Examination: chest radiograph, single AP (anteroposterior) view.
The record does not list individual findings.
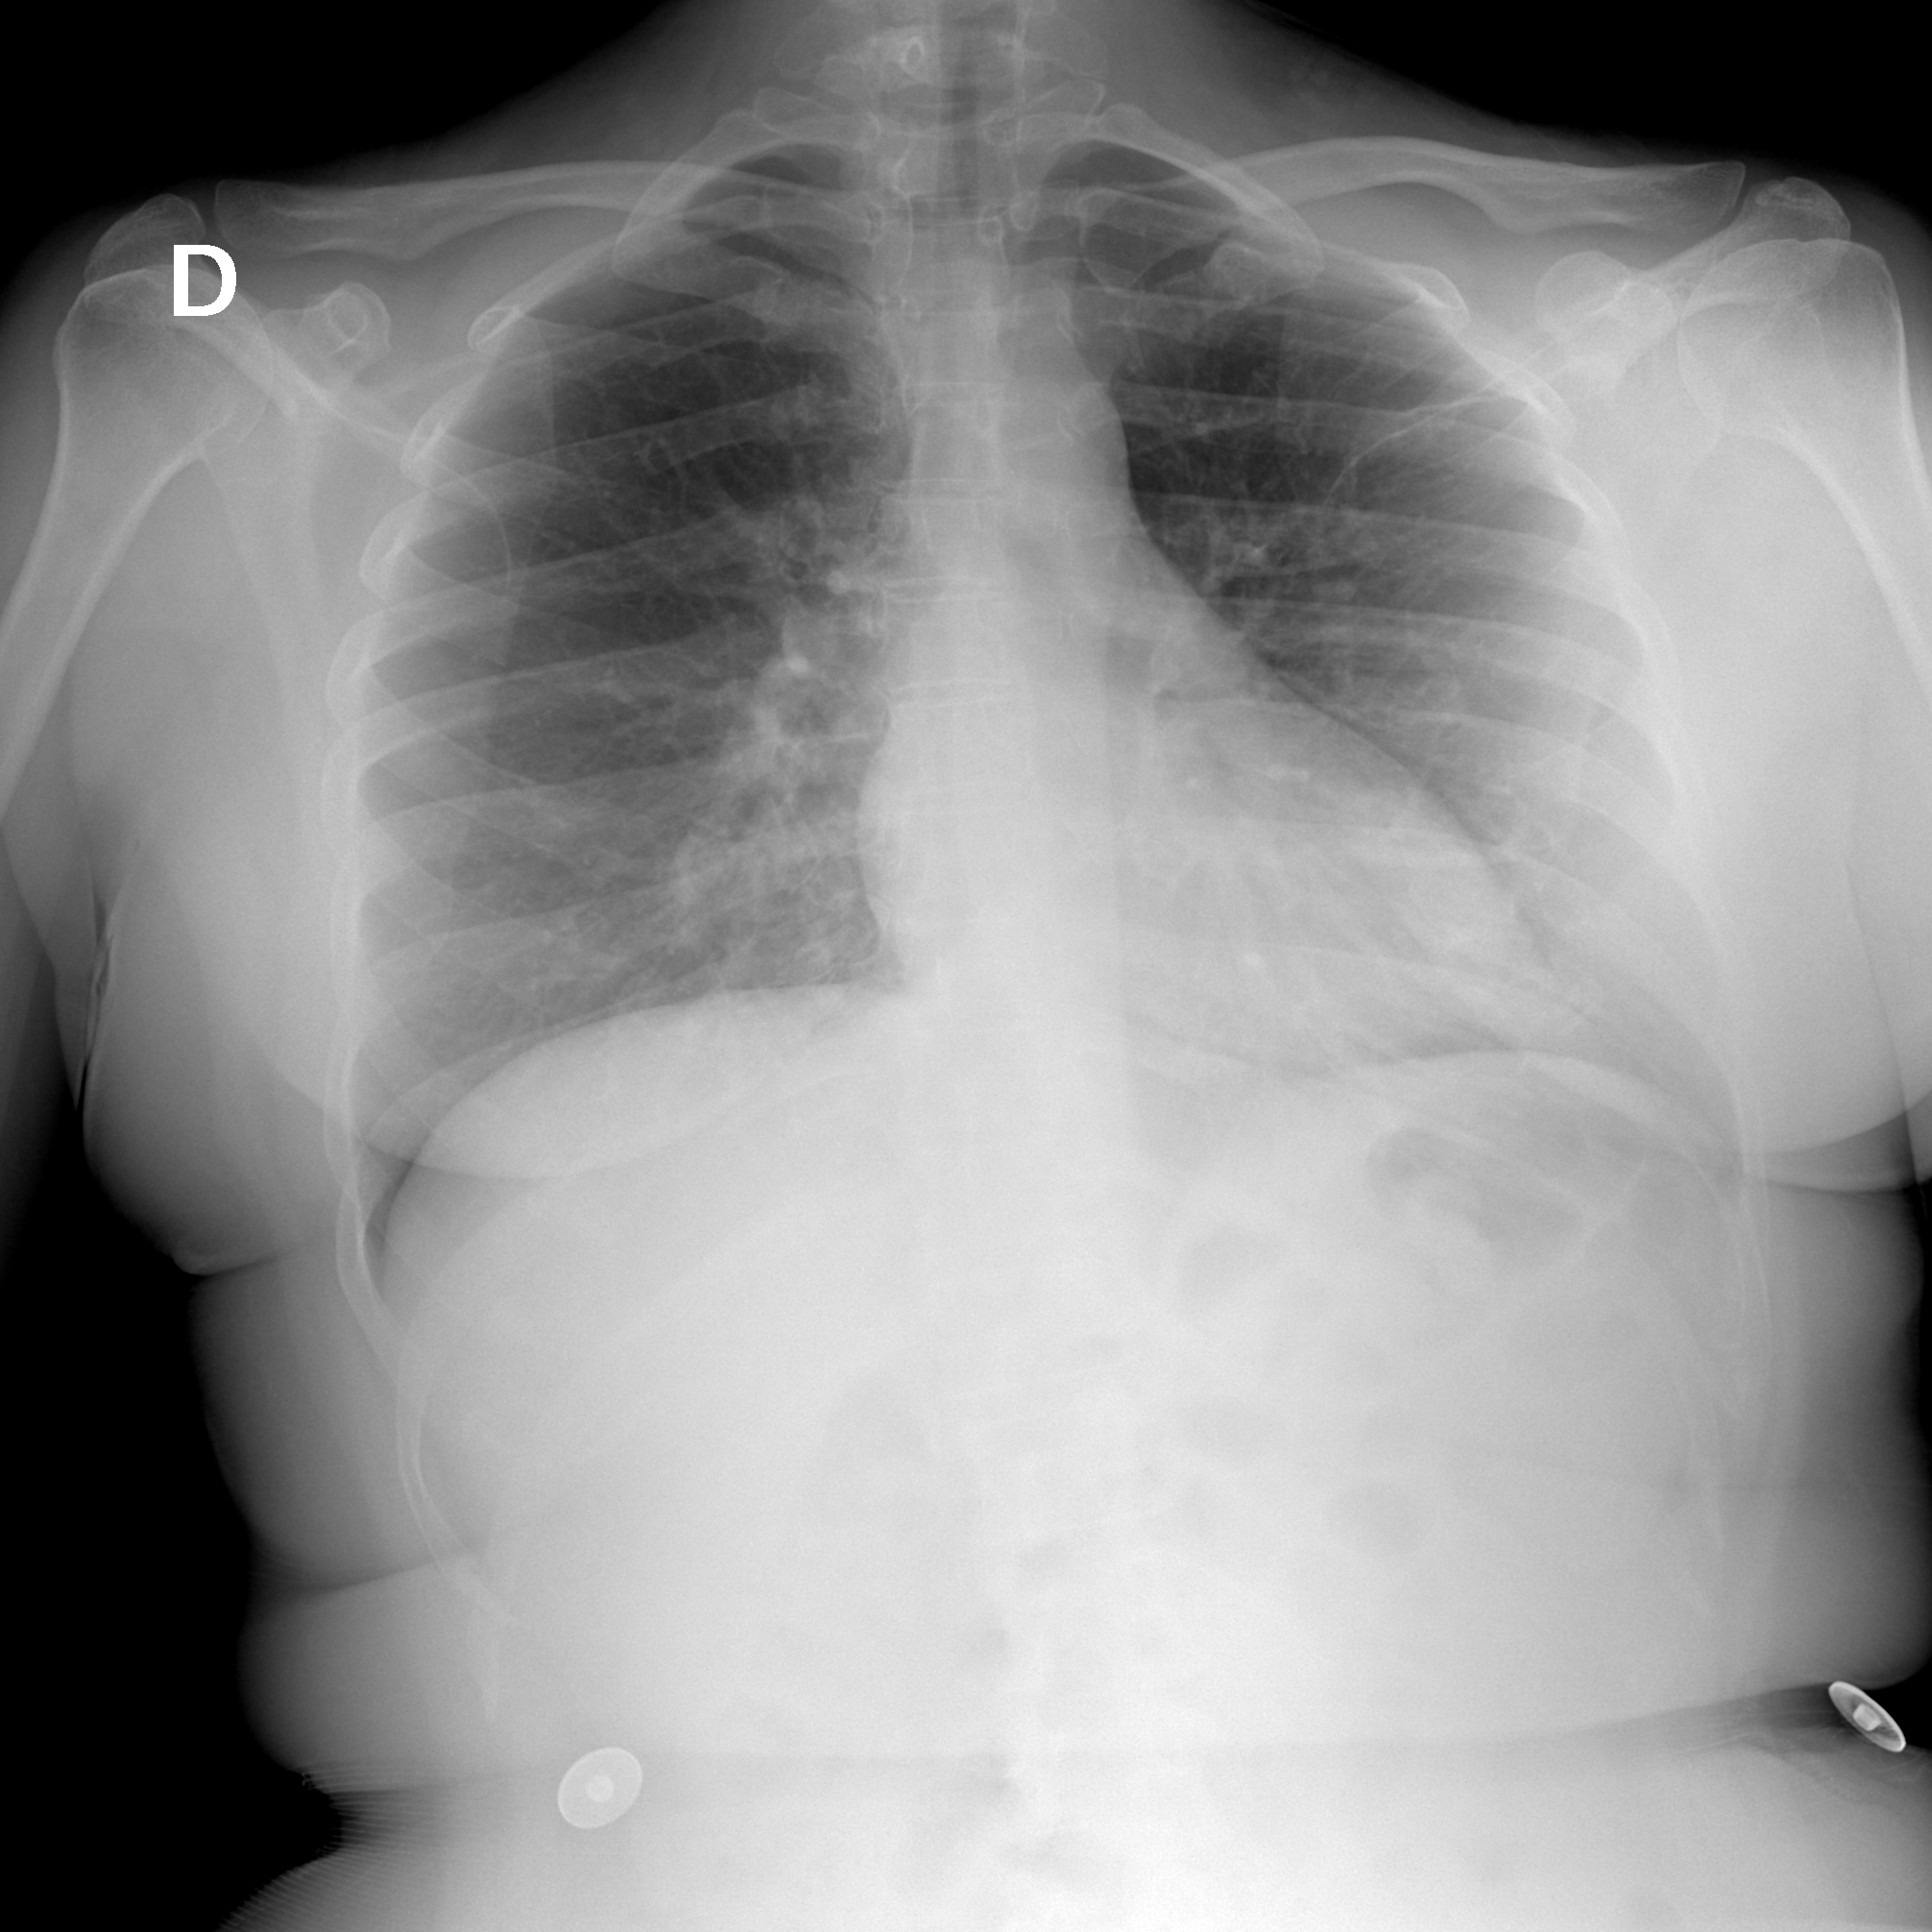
A nasopharyngeal swab confirmed SARS-CoV-2 infection in this patient.